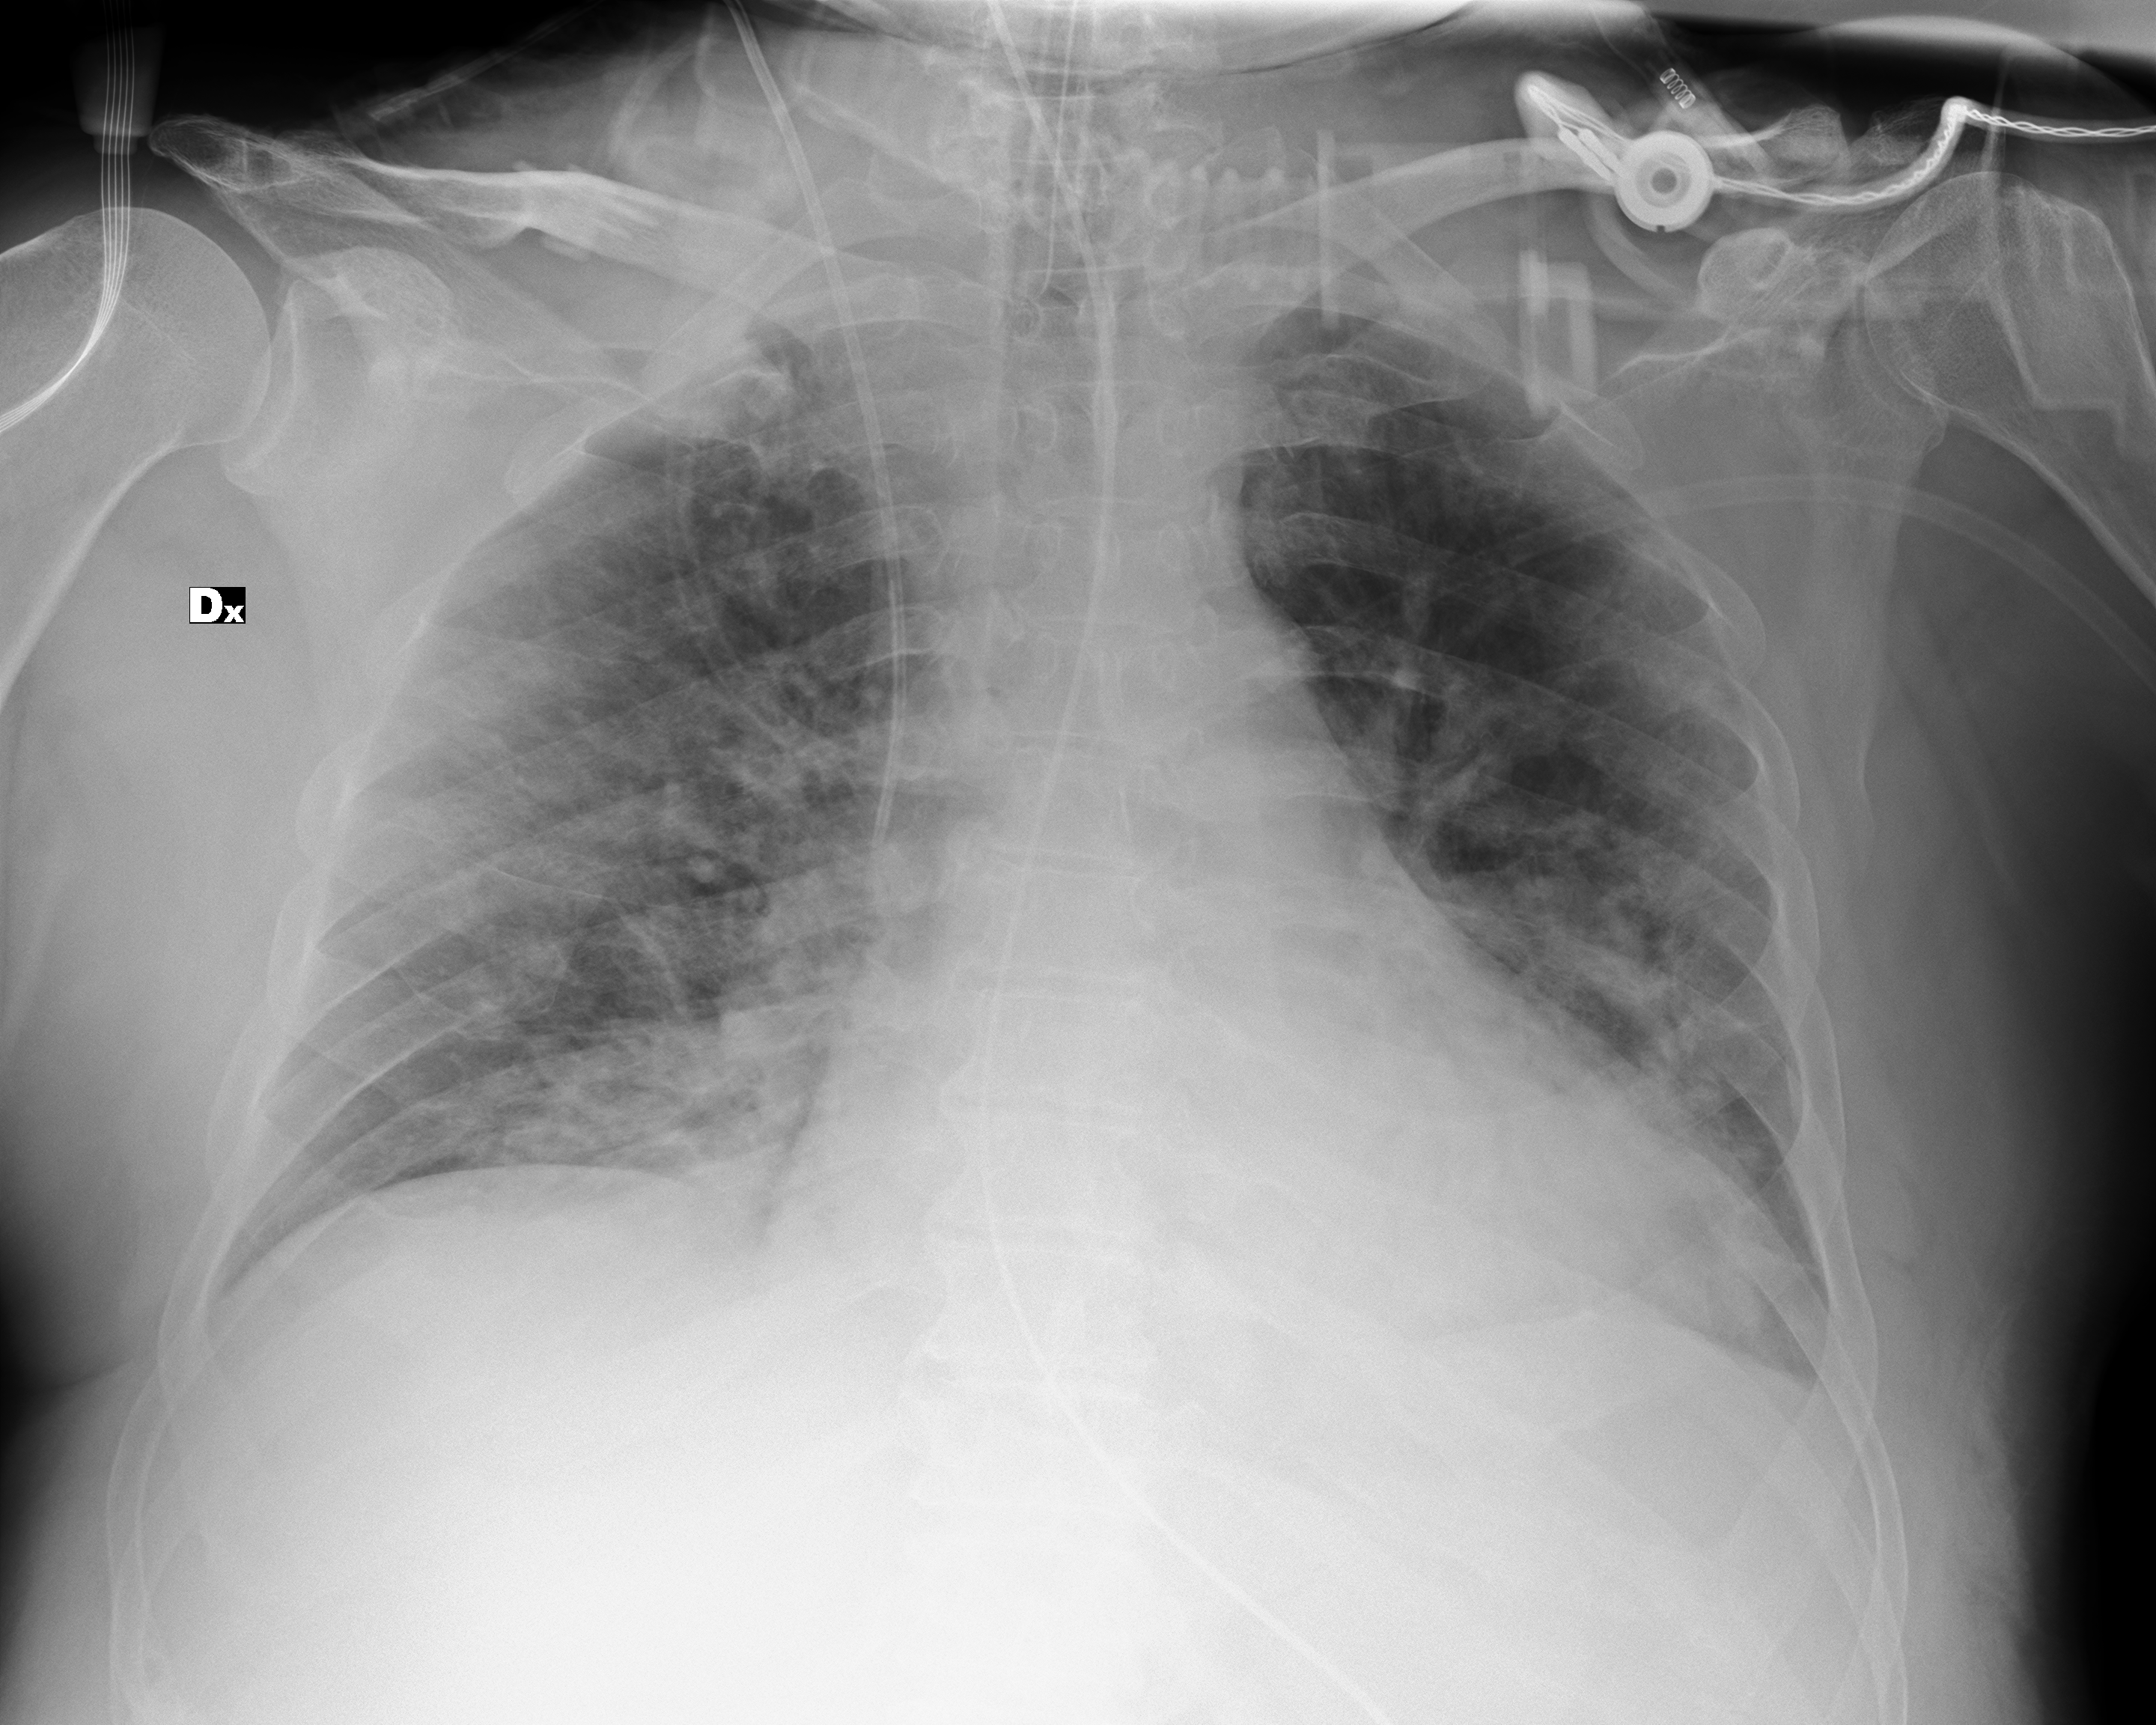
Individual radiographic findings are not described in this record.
Radiograph of the thorax.
Laboratory testing of a nasopharyngeal swab was positive for SARS-CoV-2.